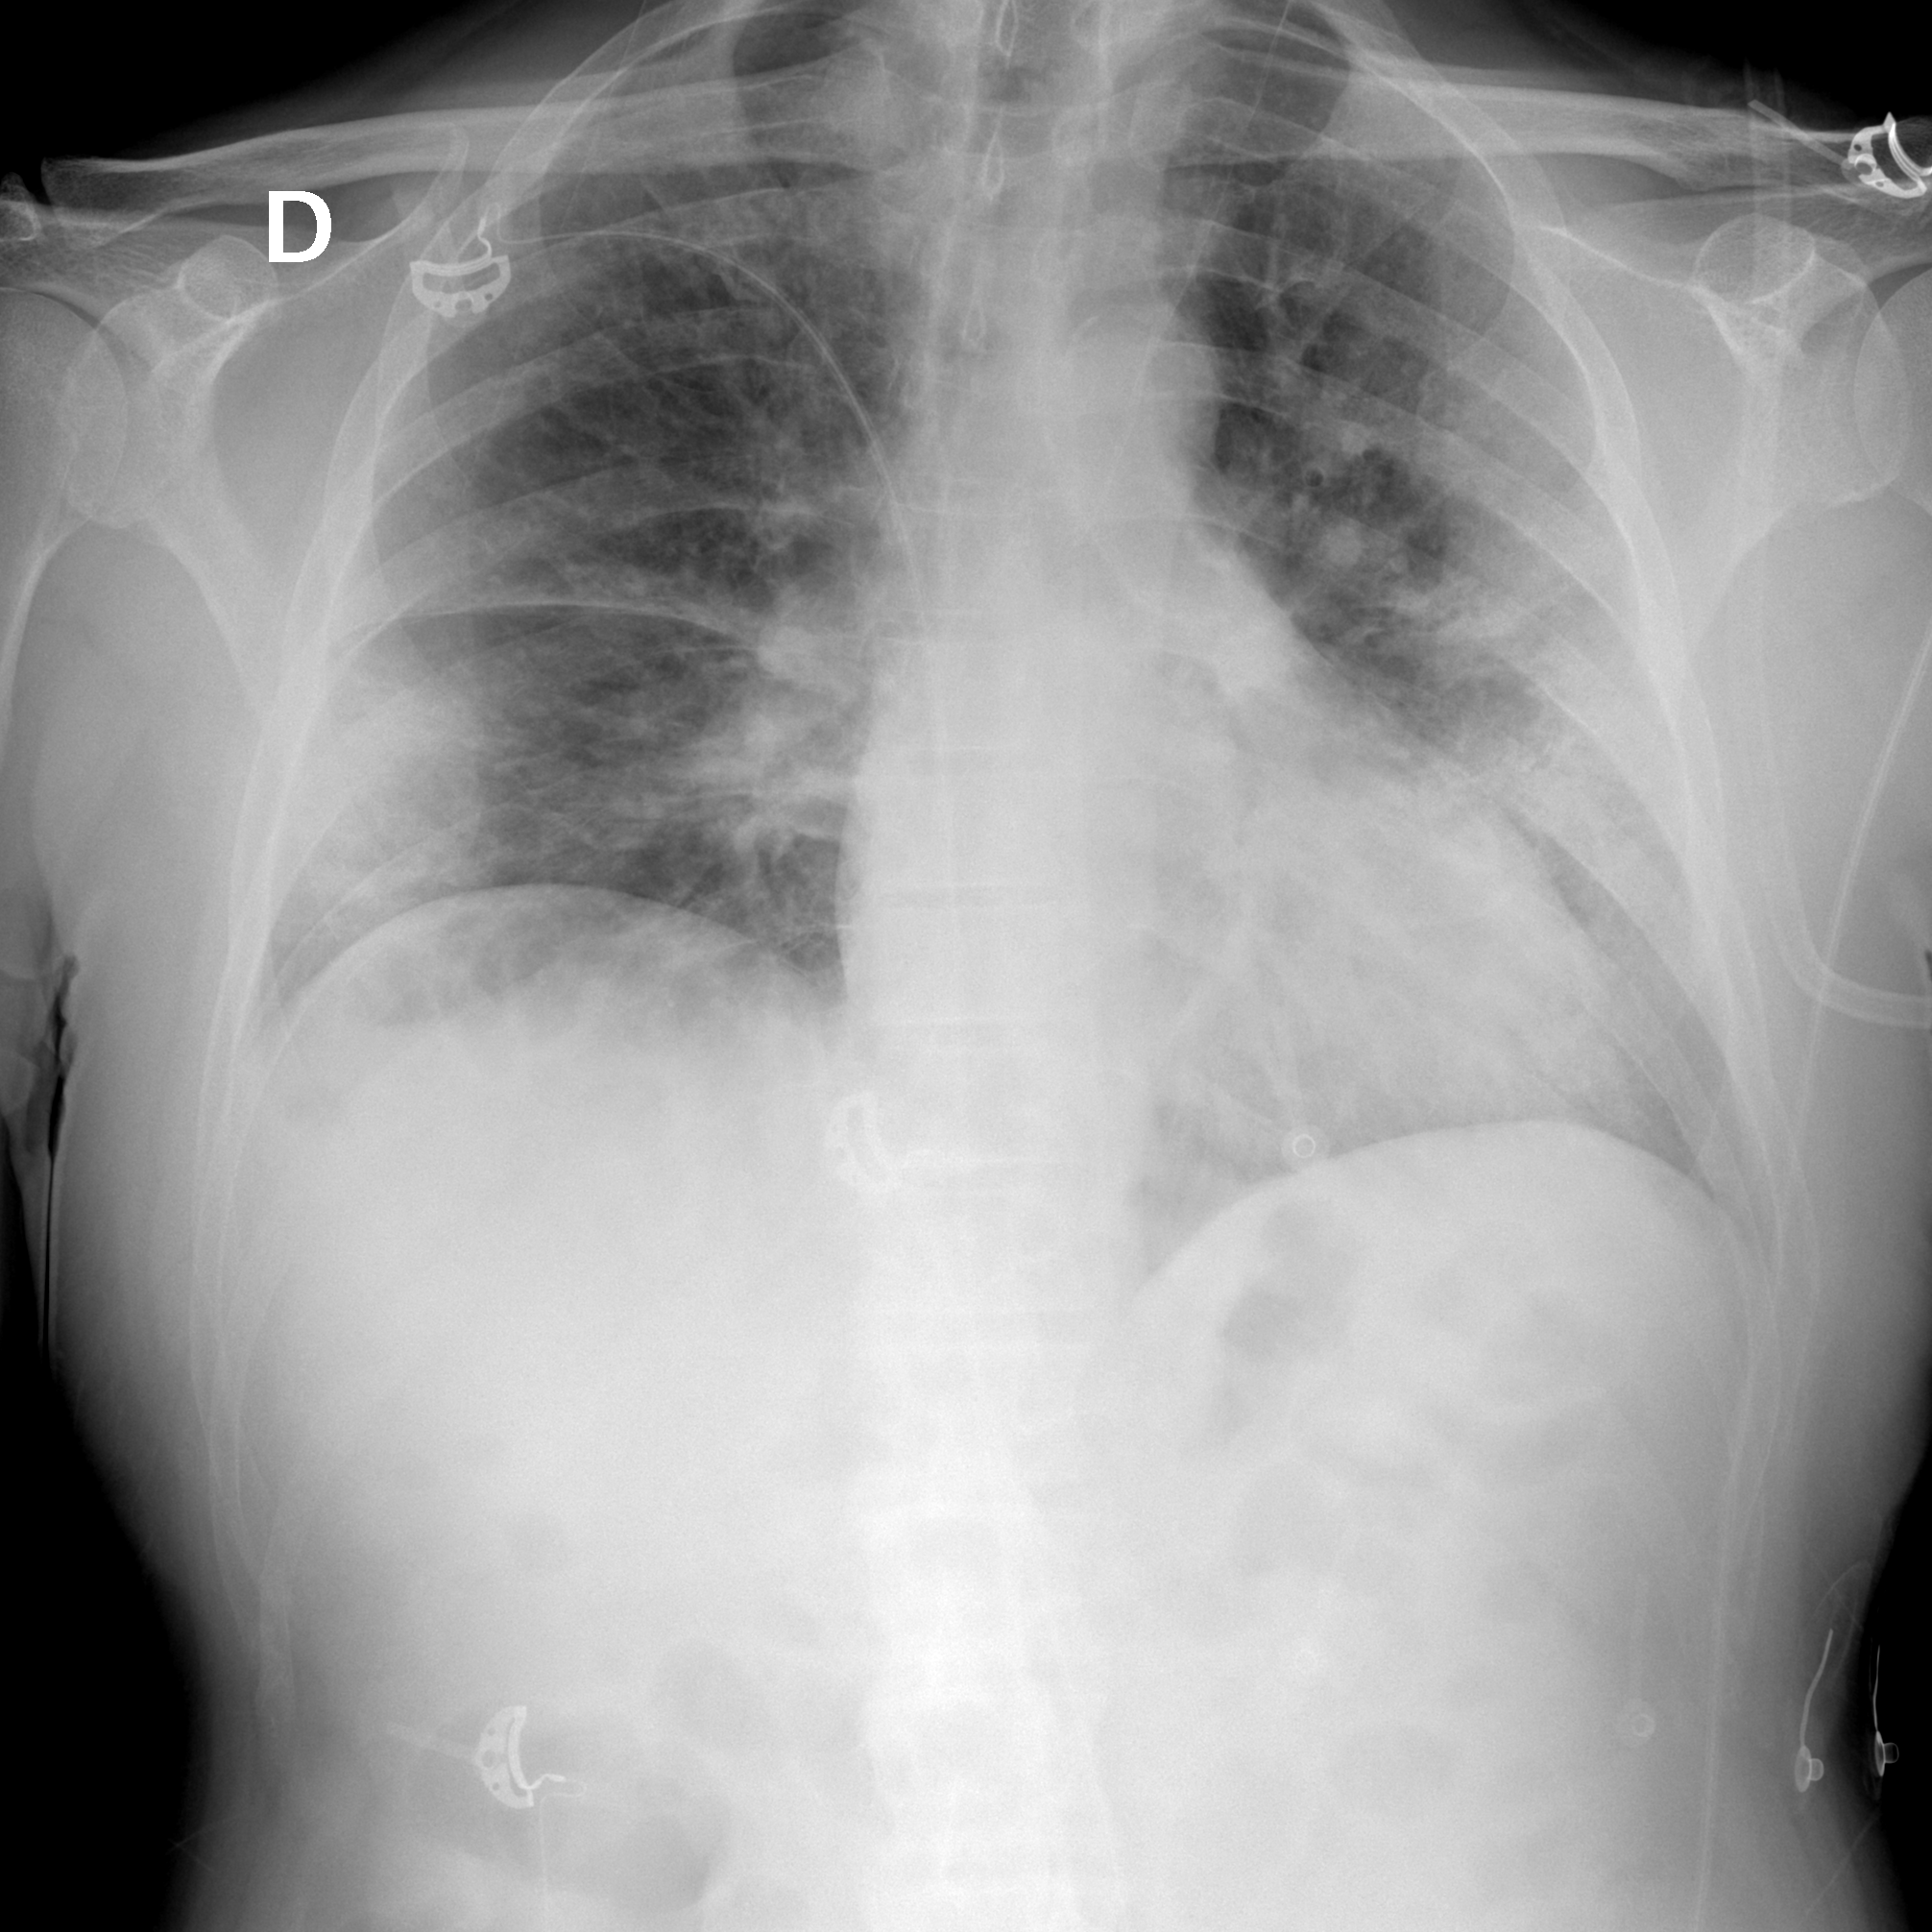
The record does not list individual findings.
Examination: chest radiograph, single AP view.
The patient's COVID-19 swab test came back positive.